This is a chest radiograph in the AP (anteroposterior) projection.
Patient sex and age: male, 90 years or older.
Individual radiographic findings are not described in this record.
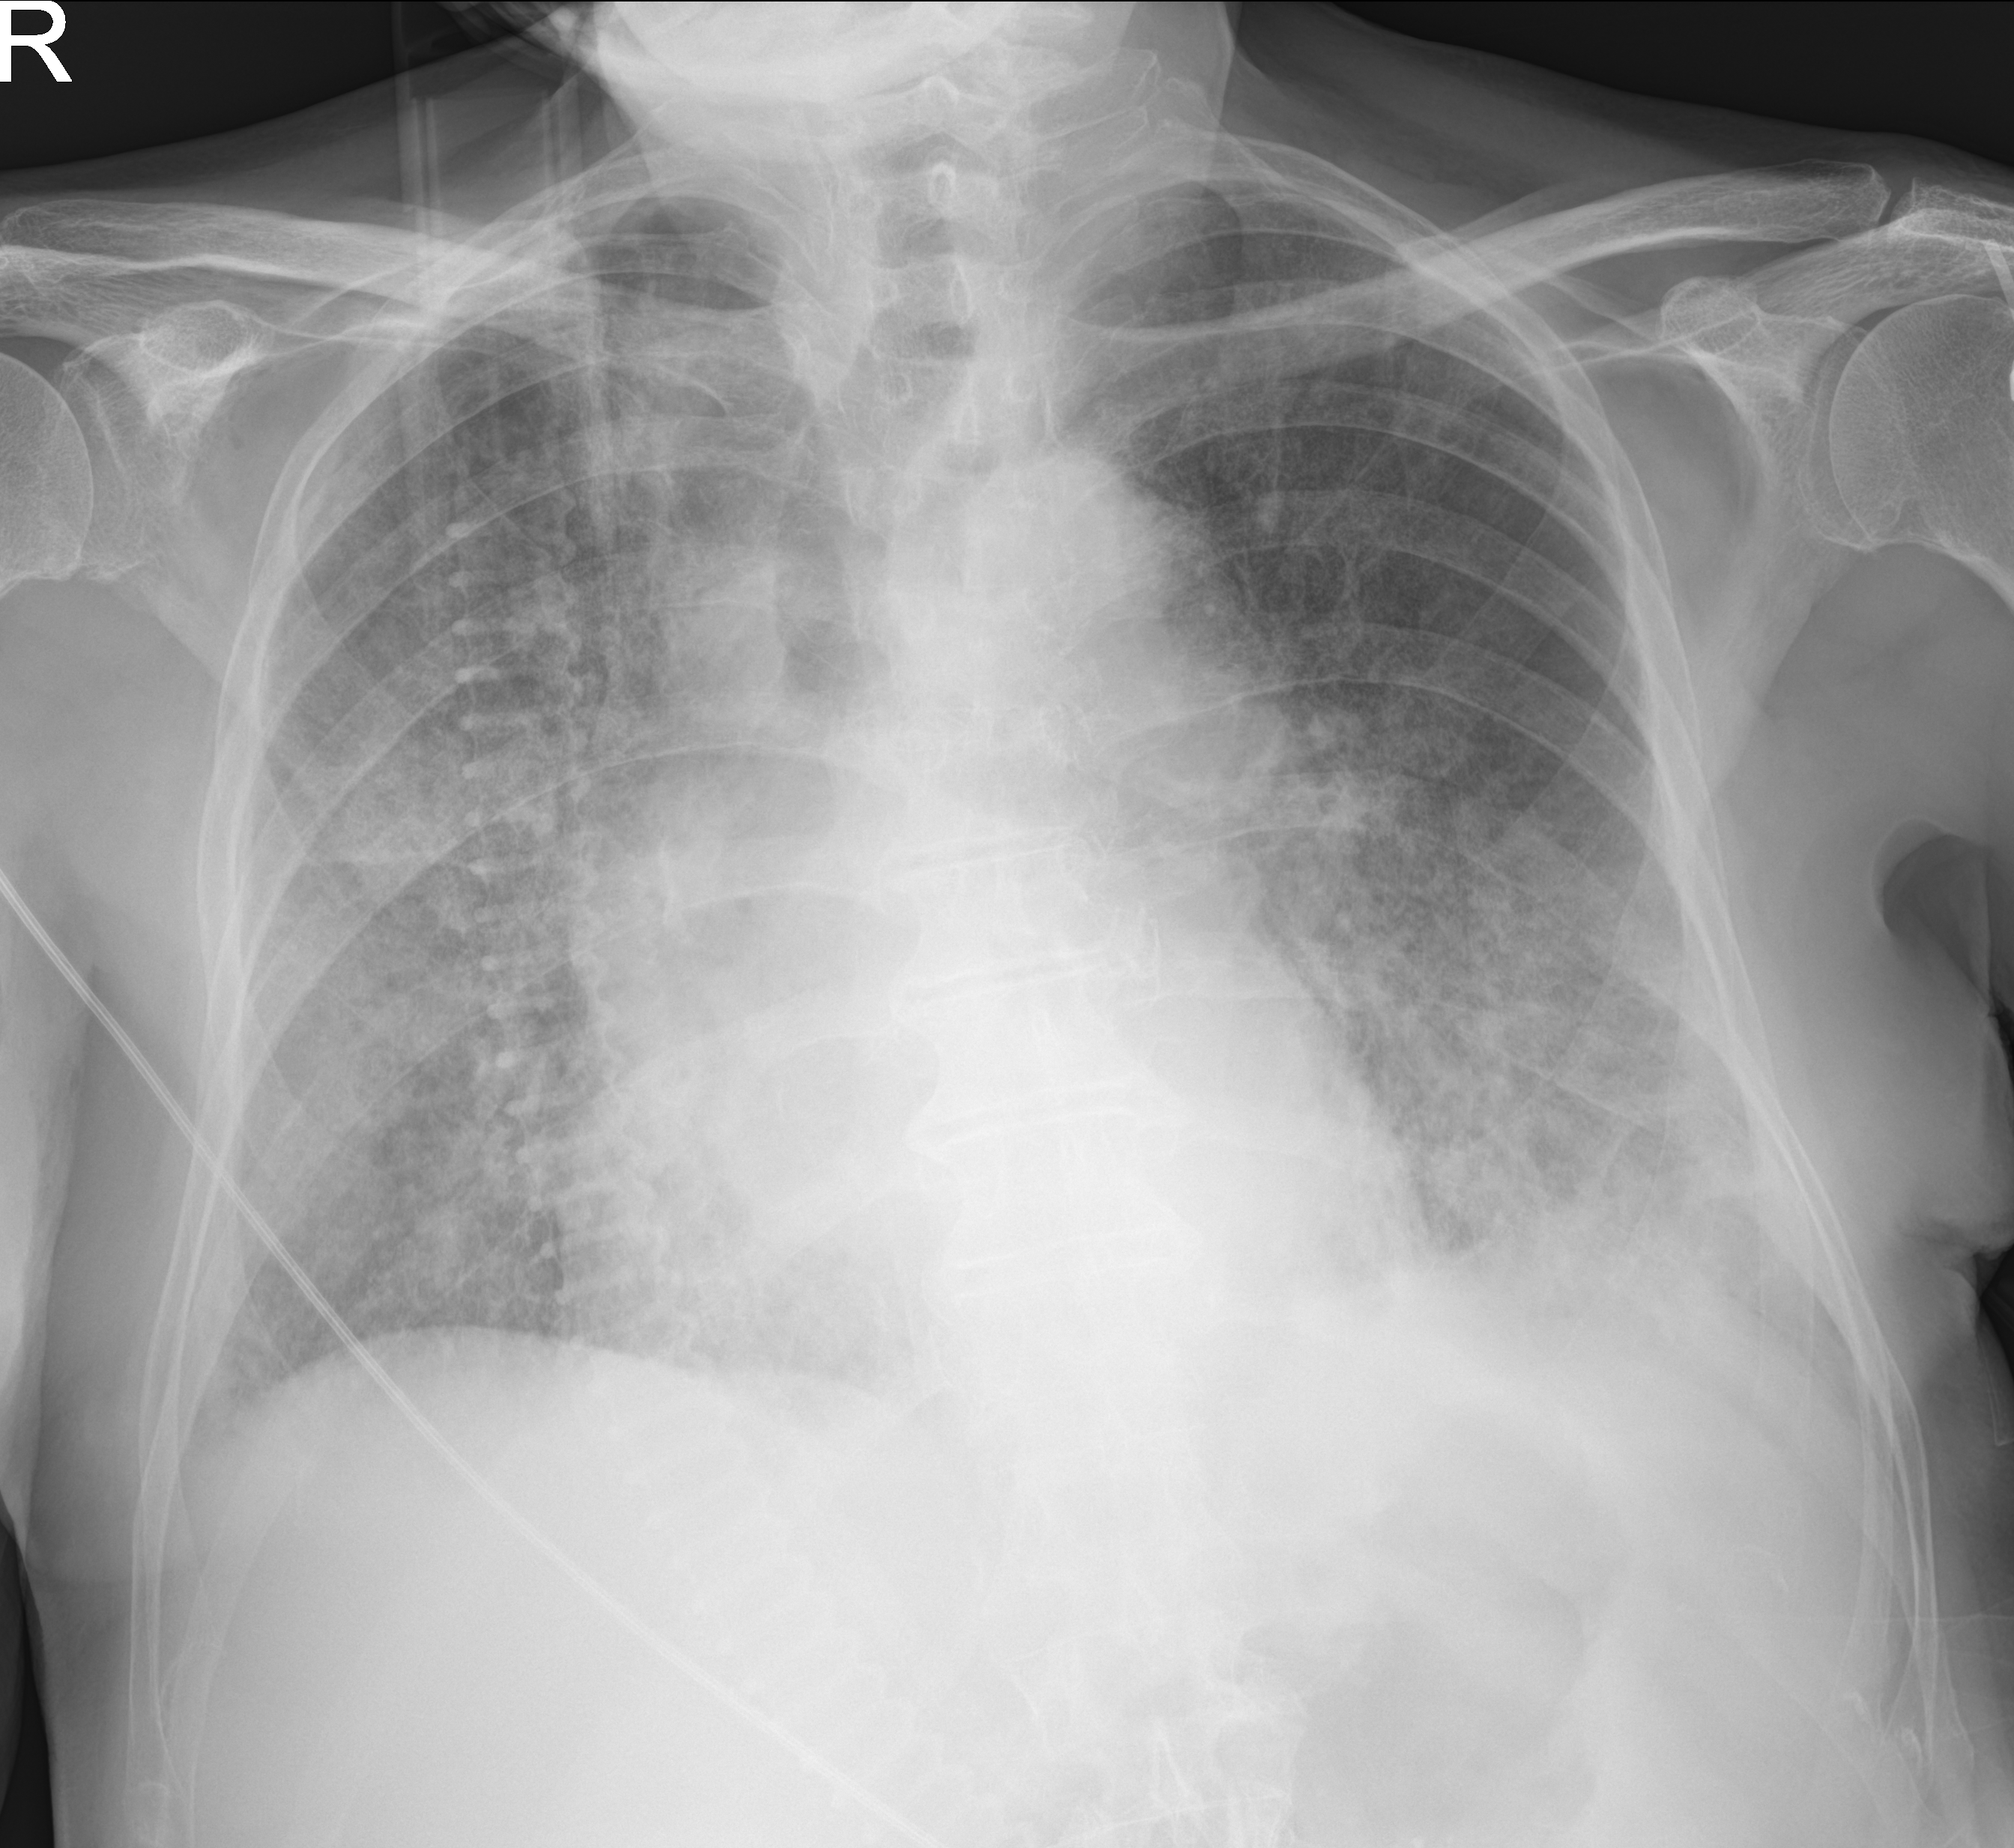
The nasopharyngeal swab was positive for SARS-CoV-2.